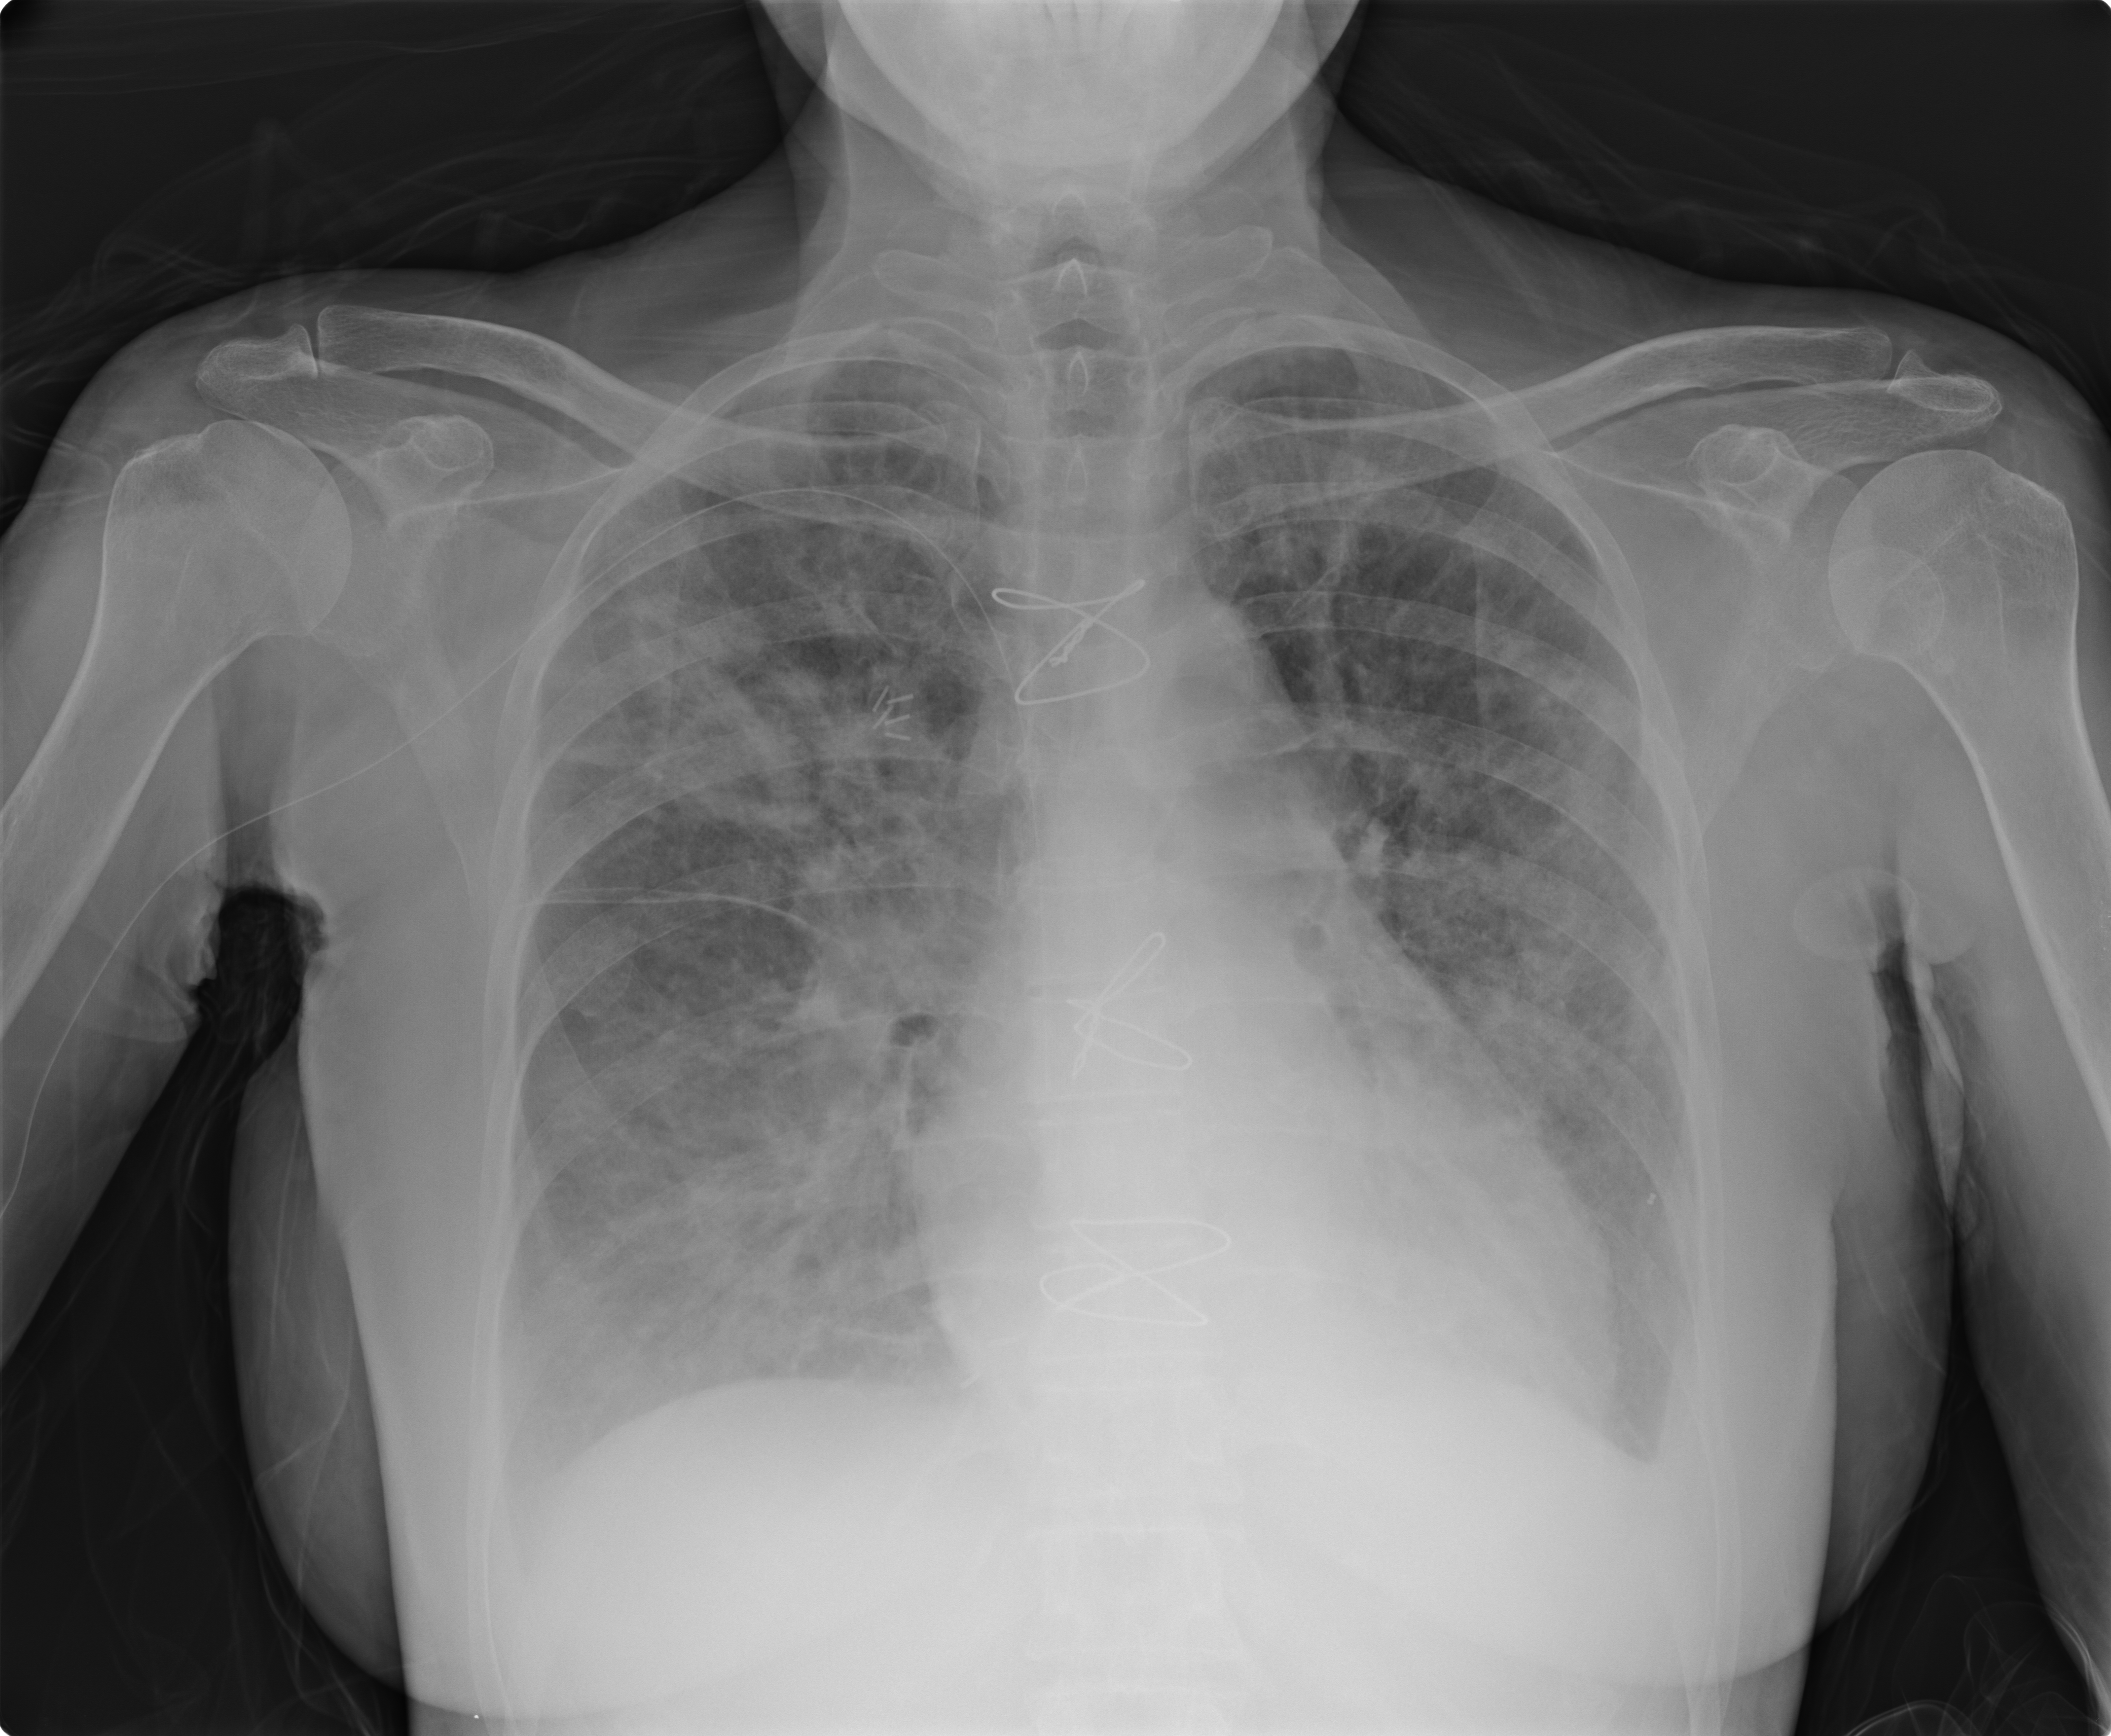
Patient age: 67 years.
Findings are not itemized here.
Study: CXR
Patient sex: female
SARS-CoV-2 swab result: positive (virus detected)
Radiologists' label: abnormal (finding recorded)